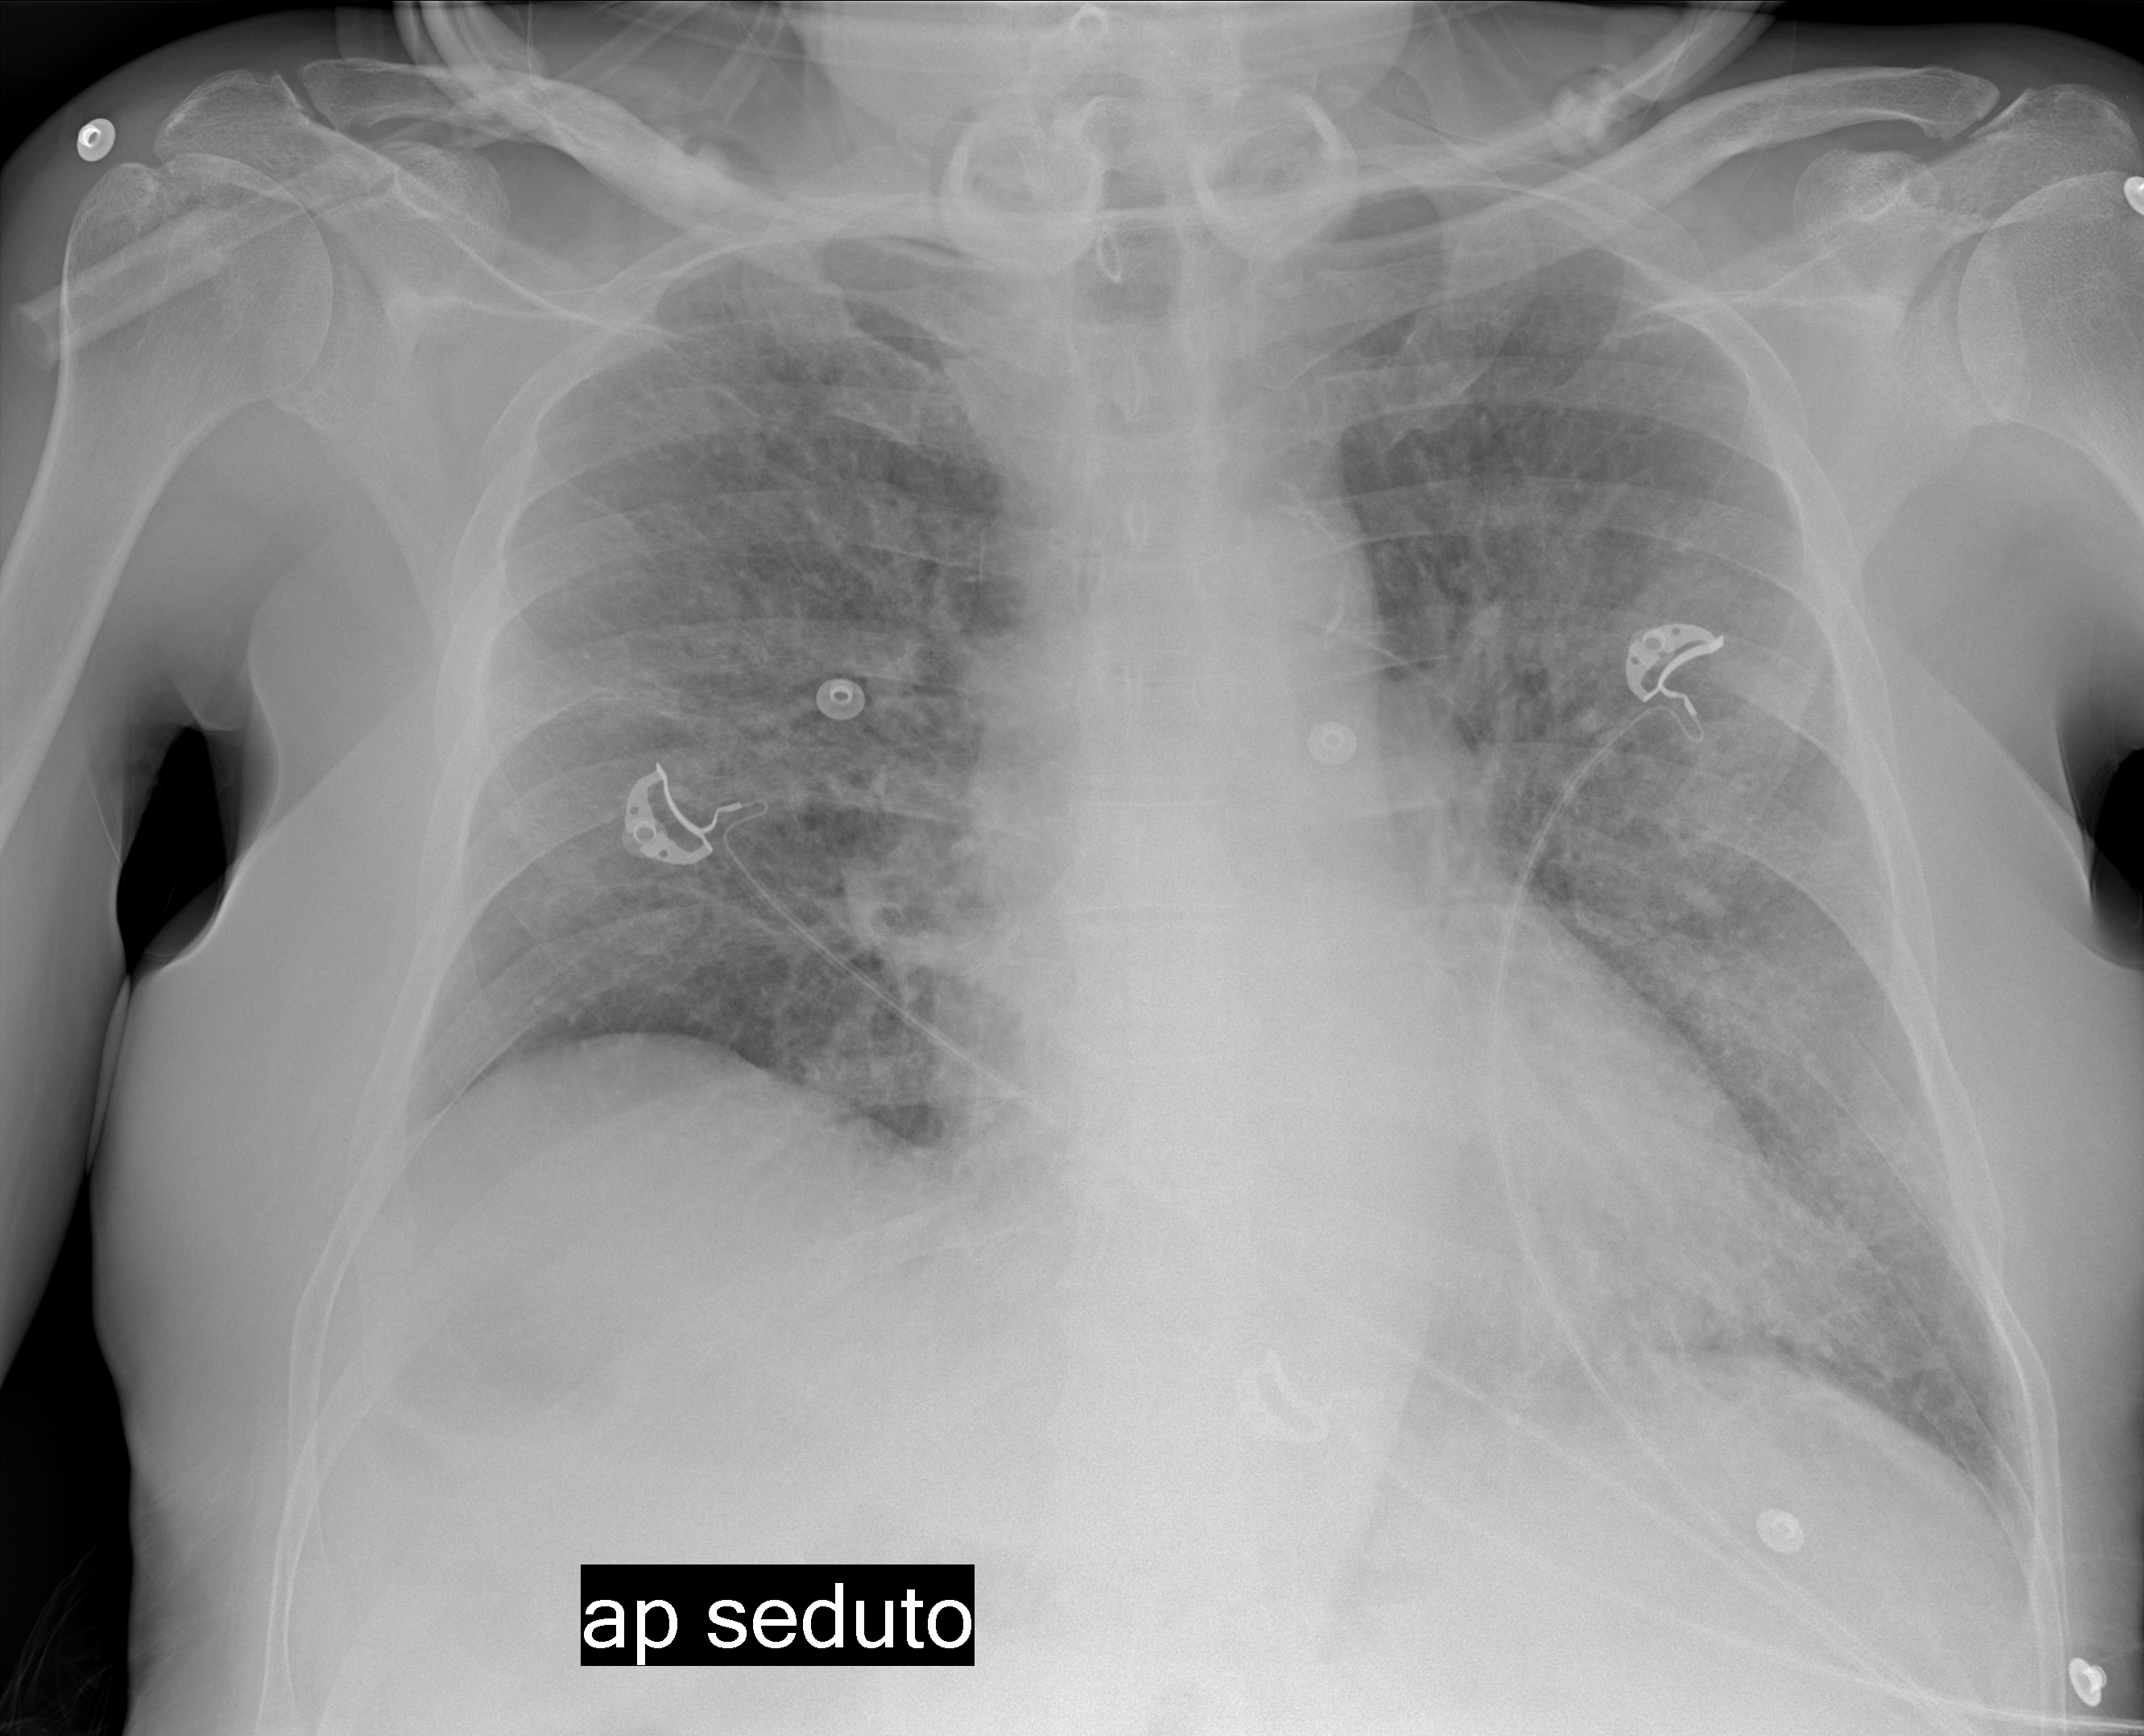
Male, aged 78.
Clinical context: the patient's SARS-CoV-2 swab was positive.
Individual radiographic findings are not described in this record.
This is a chest radiograph in the AP (anteroposterior) projection.
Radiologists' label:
Abnormal (finding recorded).